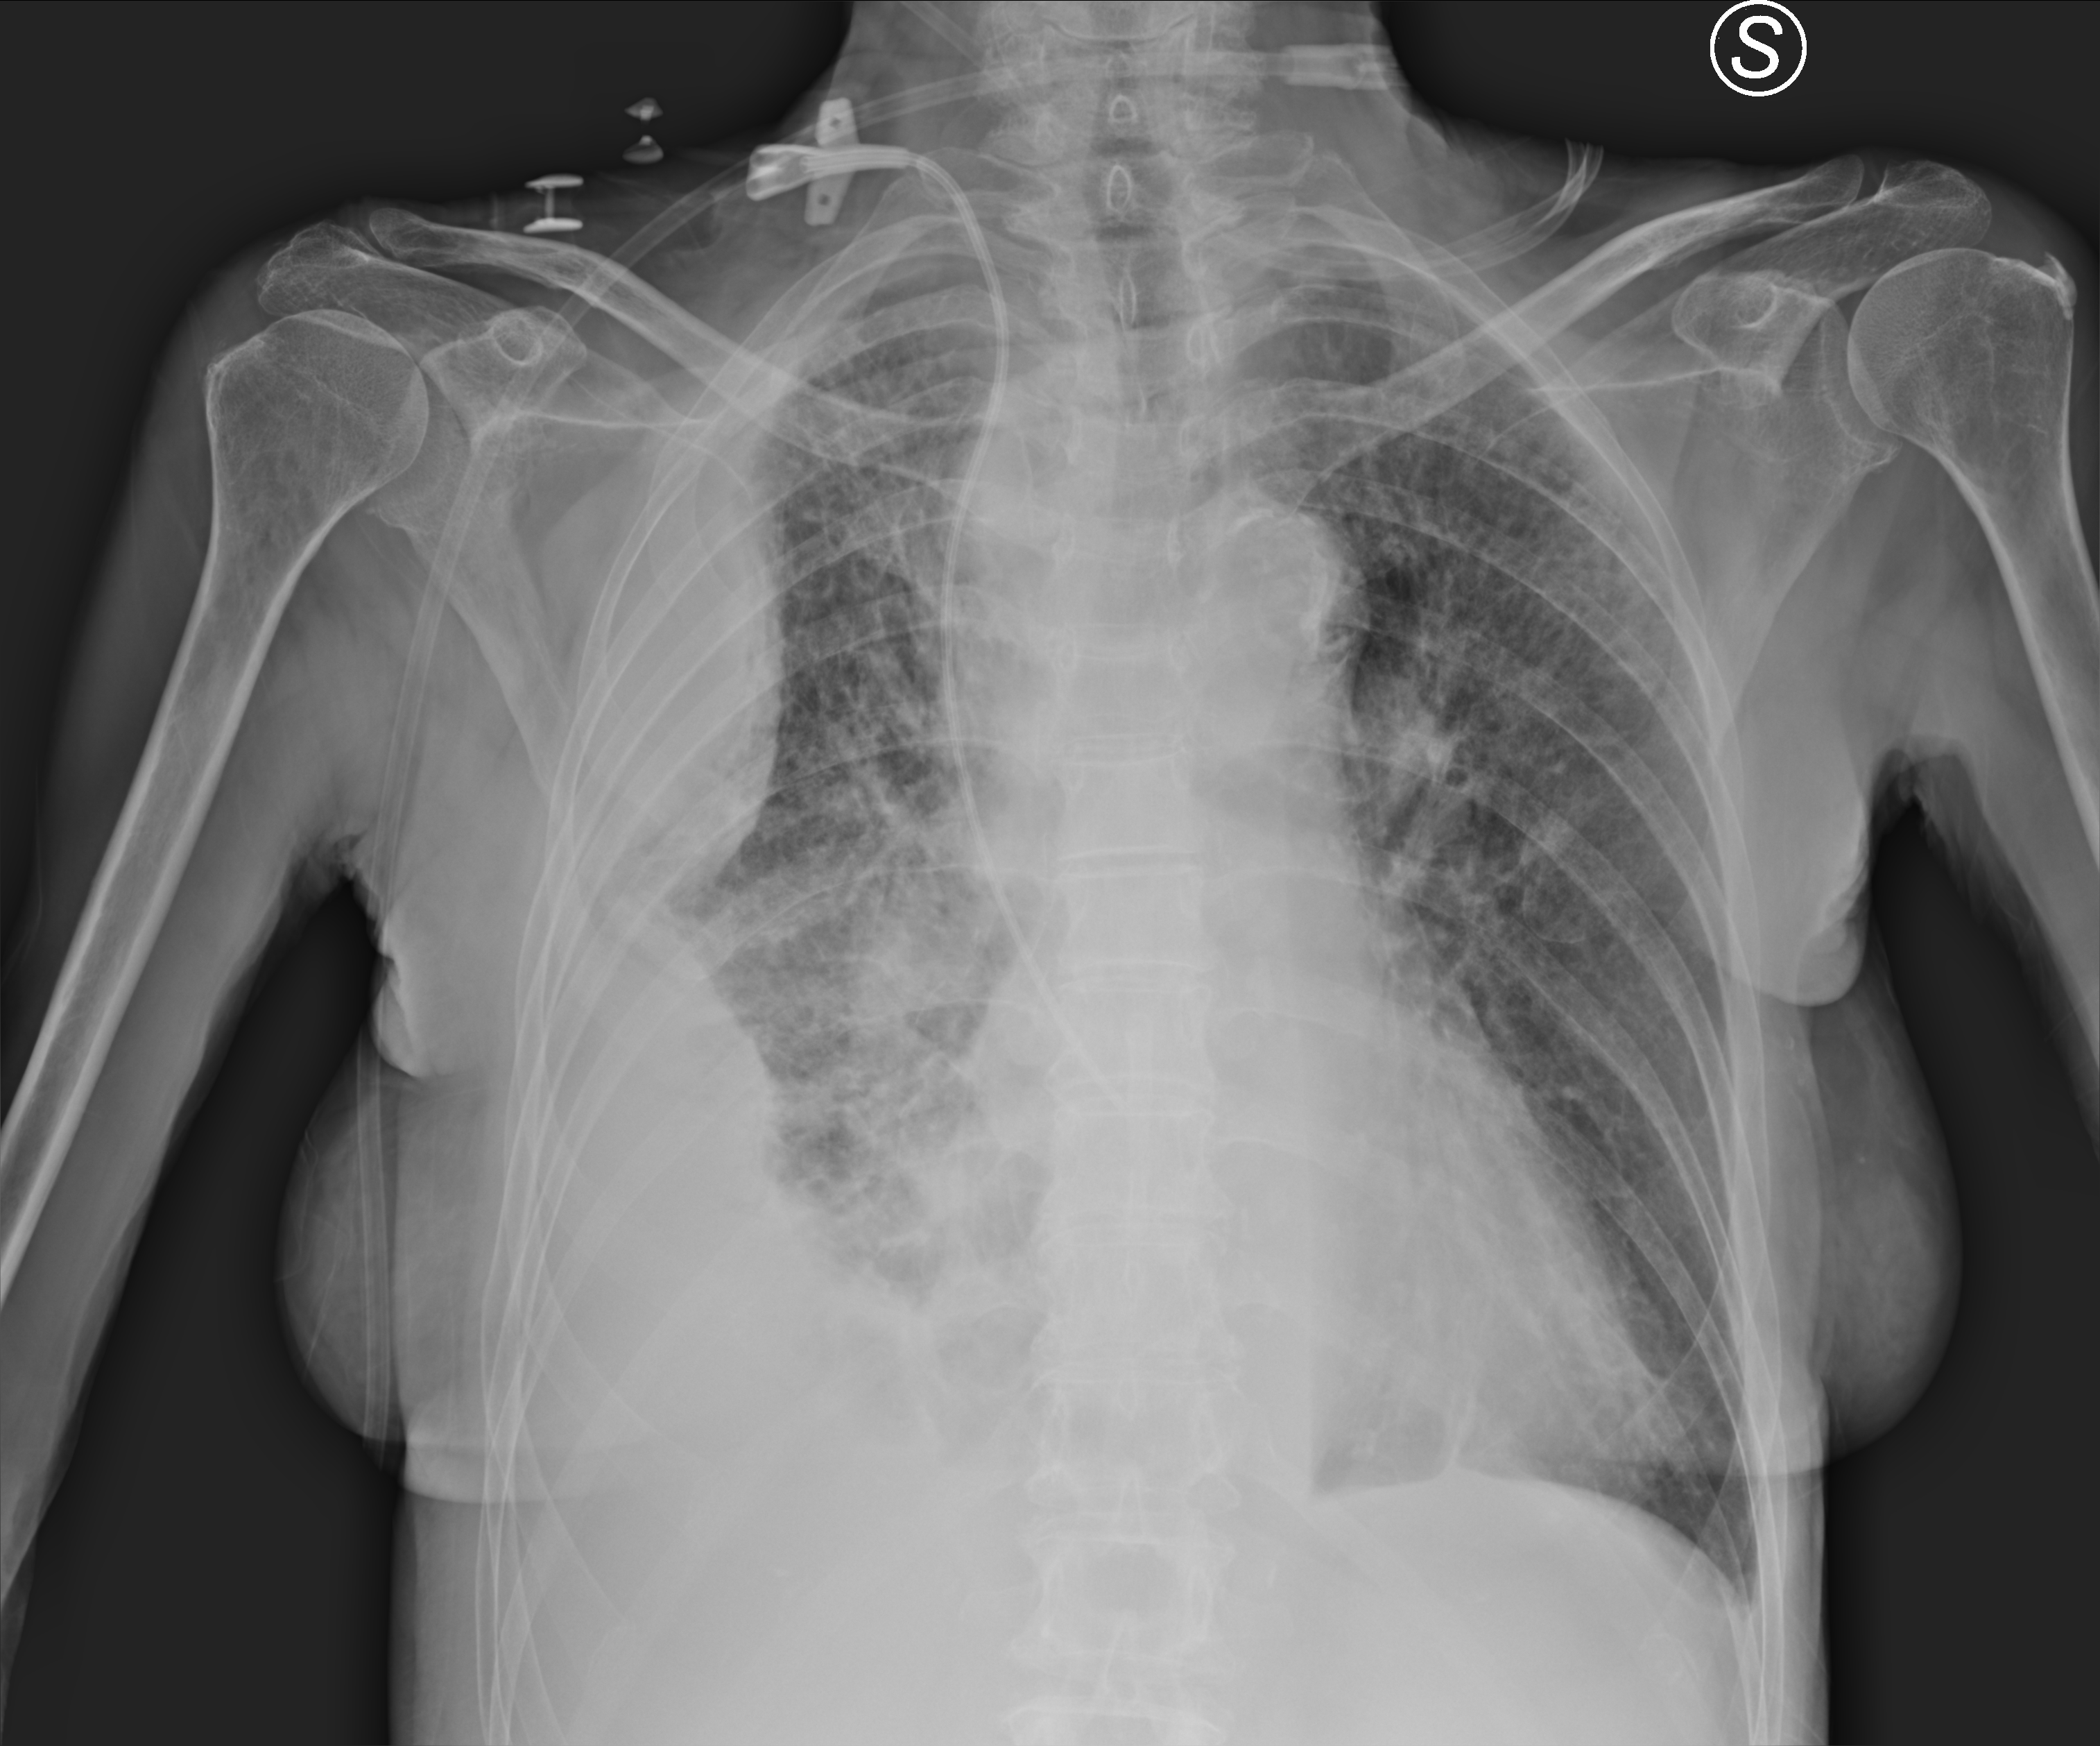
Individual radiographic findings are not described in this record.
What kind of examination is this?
Examination: chest radiograph, single AP (anteroposterior) view.
A nasopharyngeal swab confirmed SARS-CoV-2 infection in this patient.